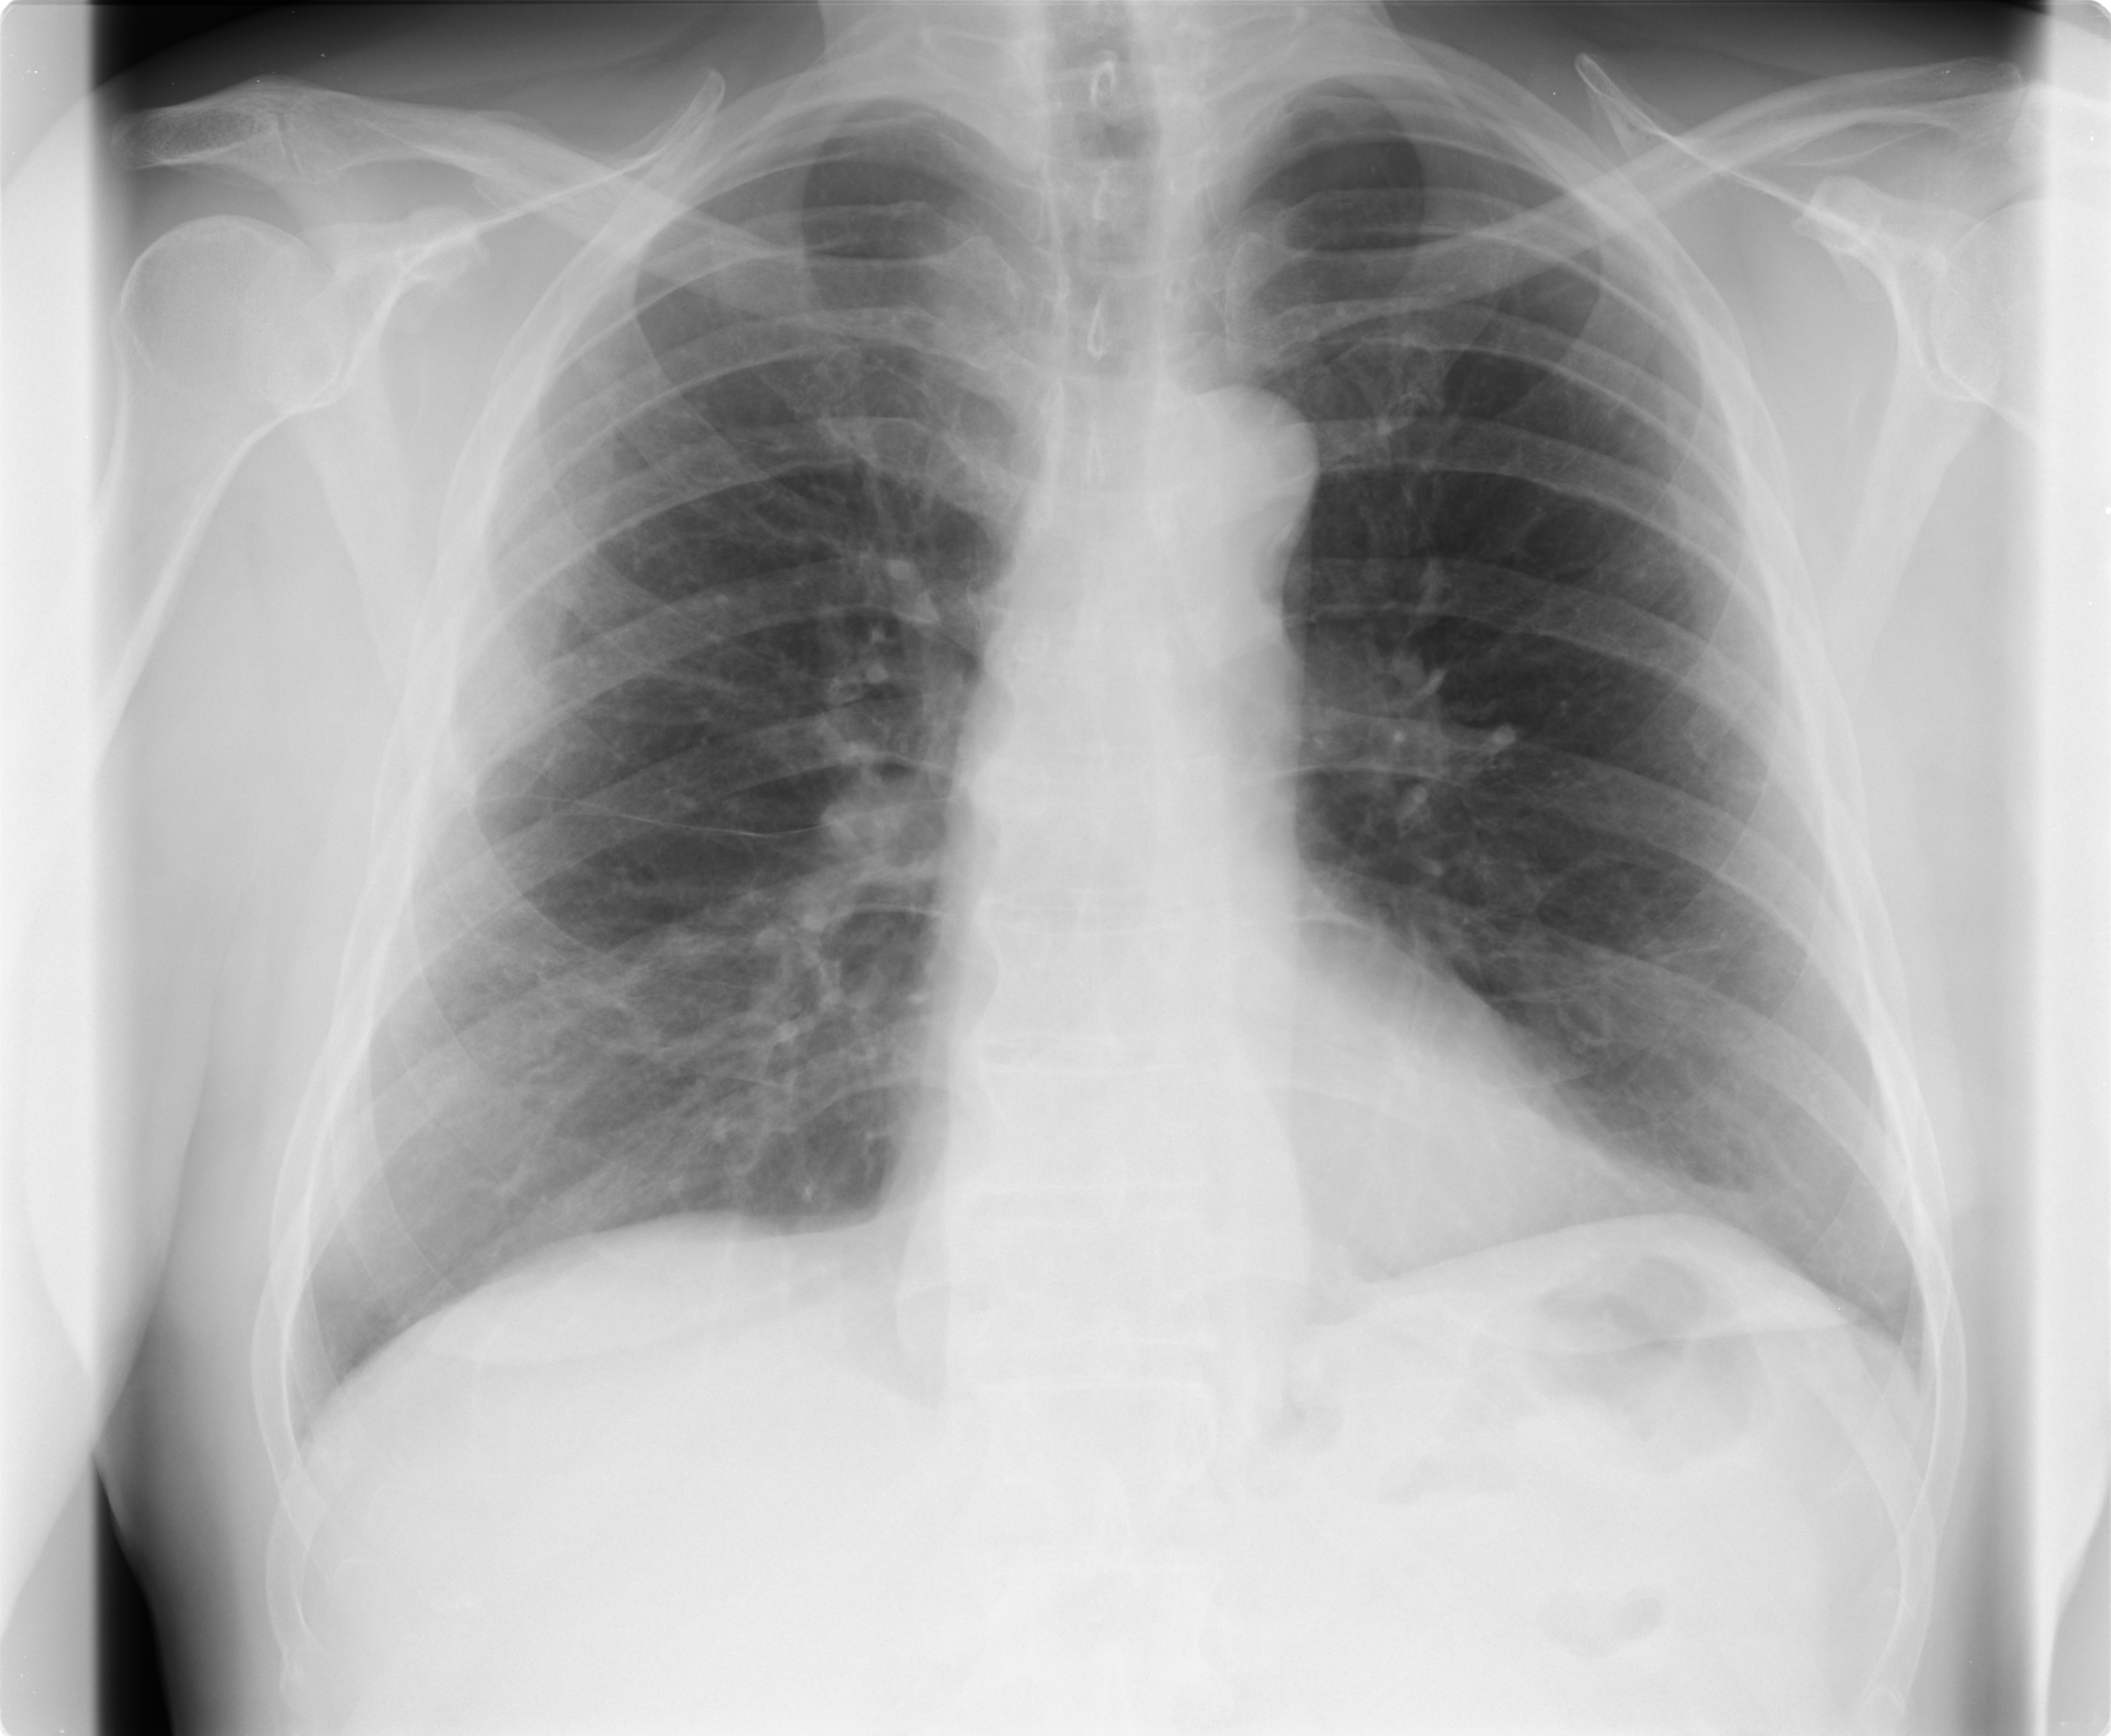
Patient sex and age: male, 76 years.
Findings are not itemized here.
Plain film of the chest.
On radiologist review, no apparent lung pathology was seen.
A nasopharyngeal swab confirmed SARS-CoV-2 infection in this patient.